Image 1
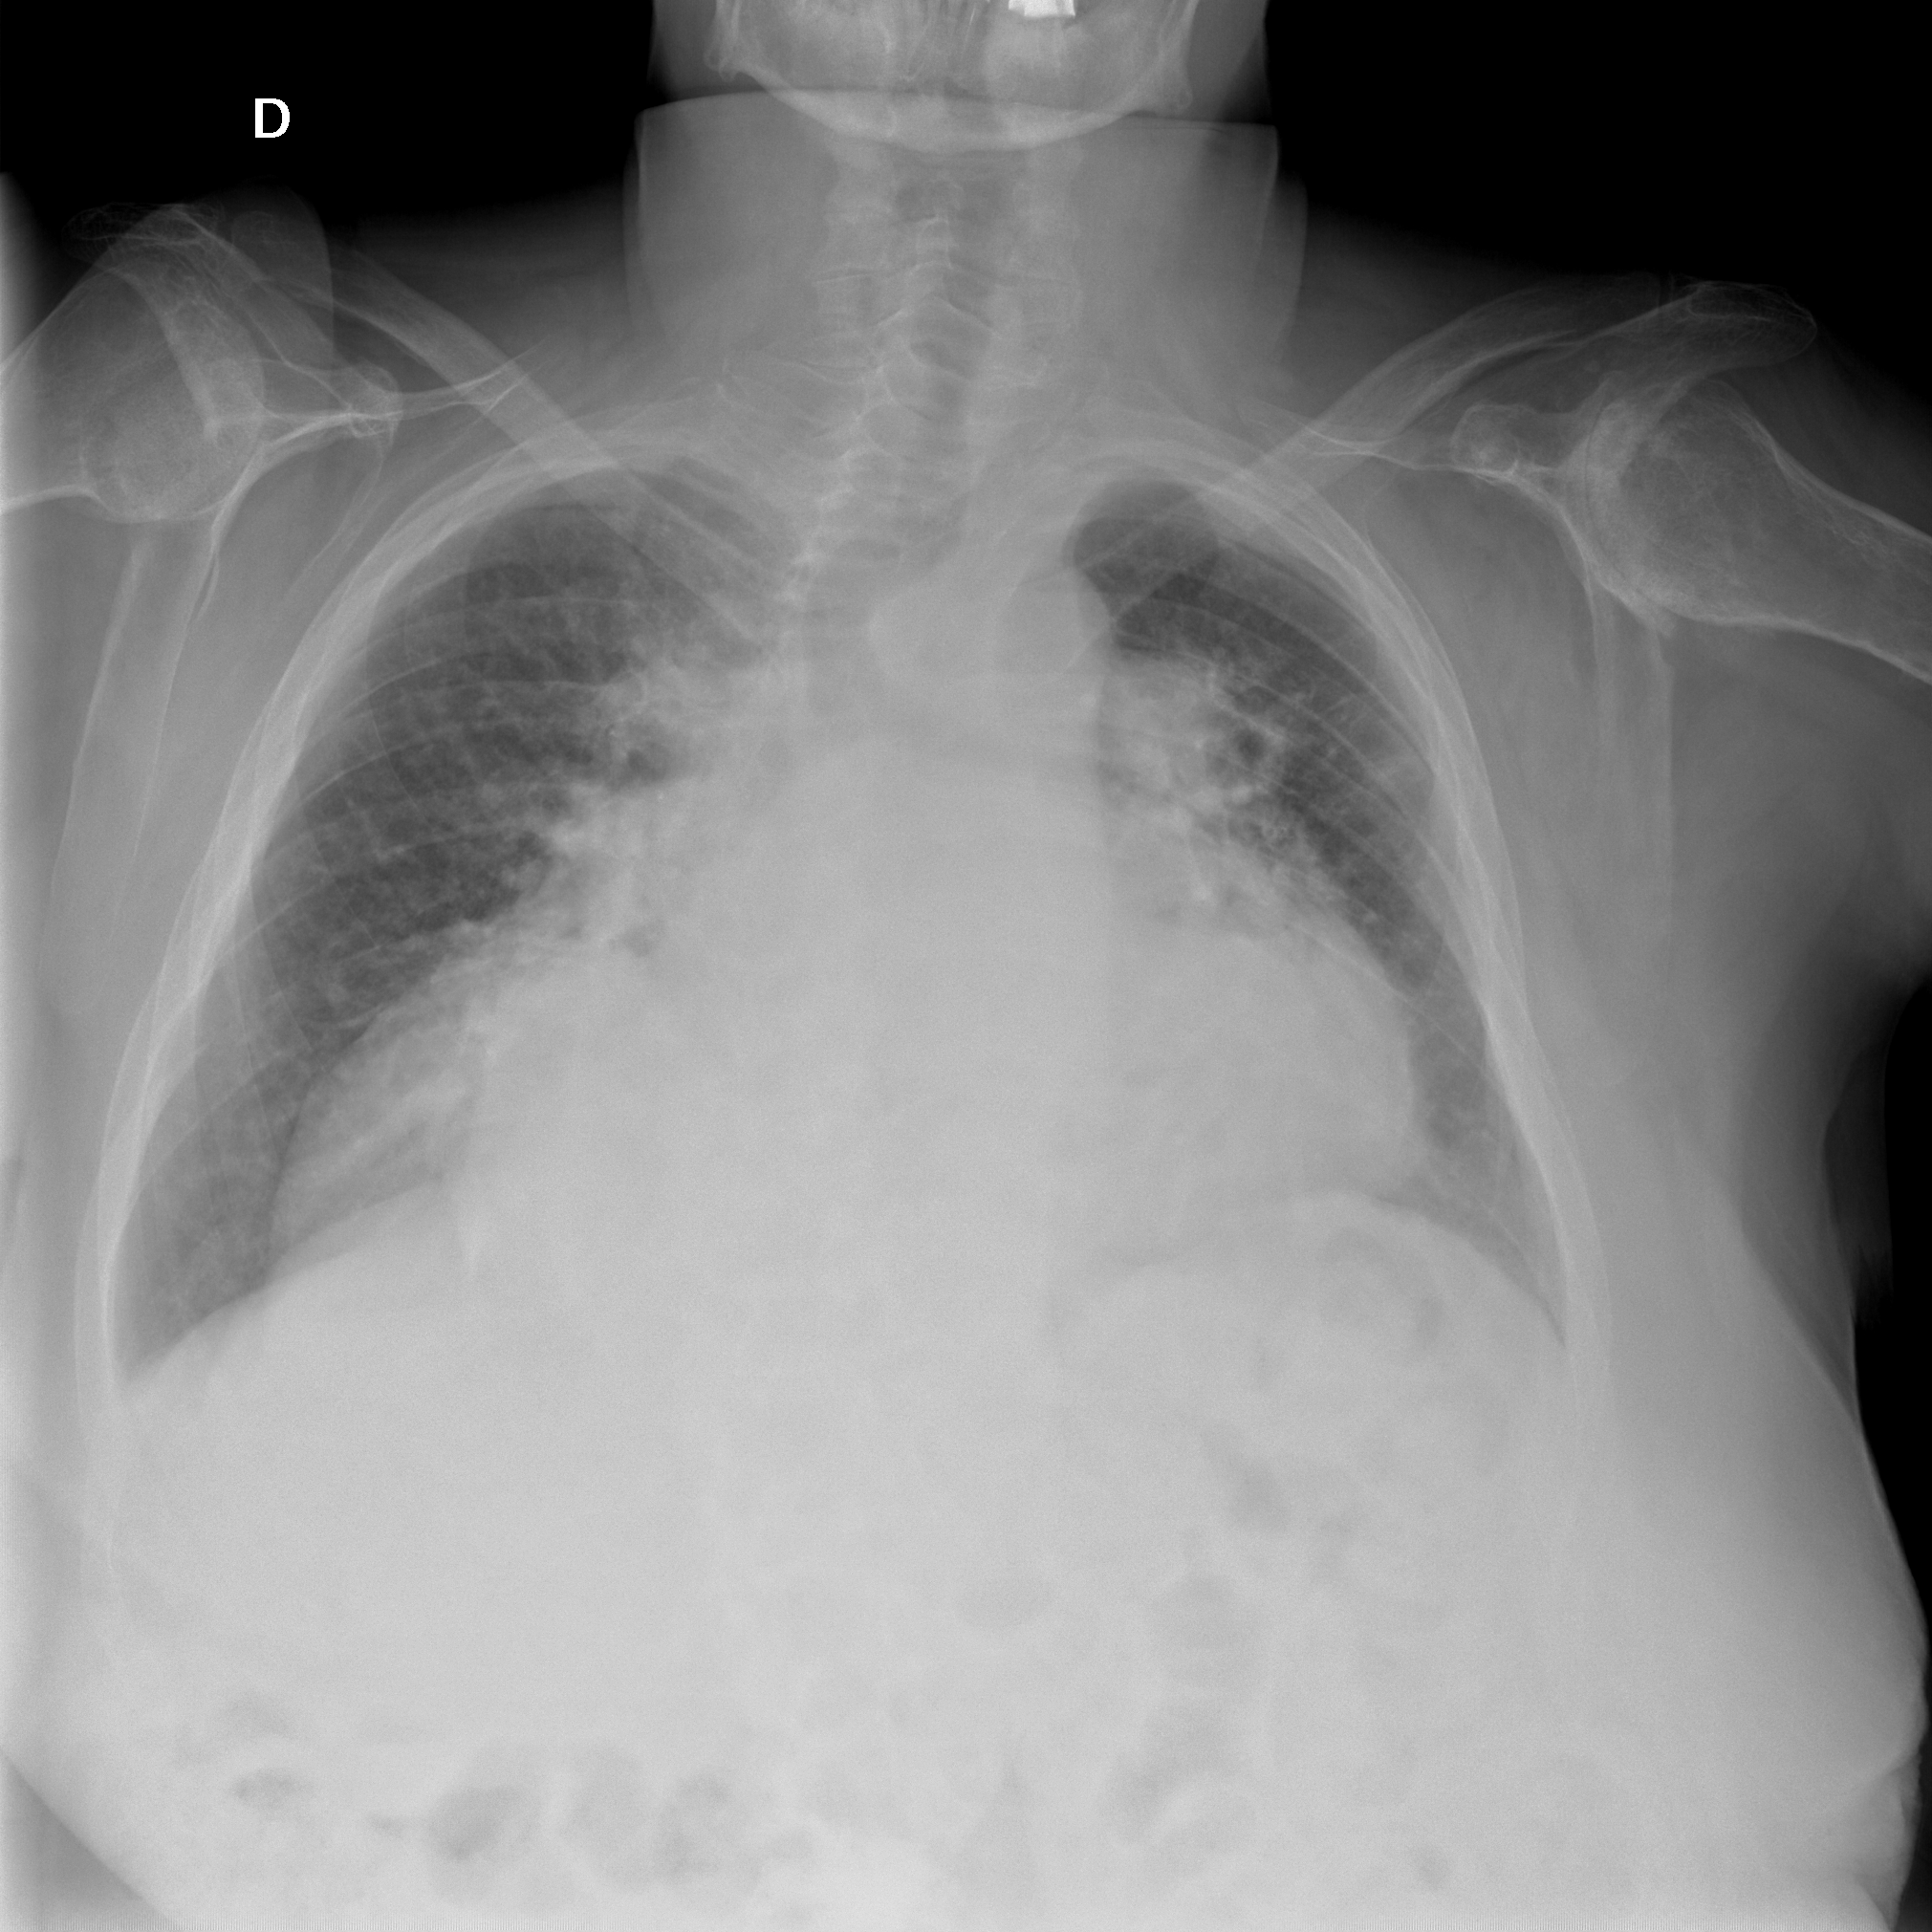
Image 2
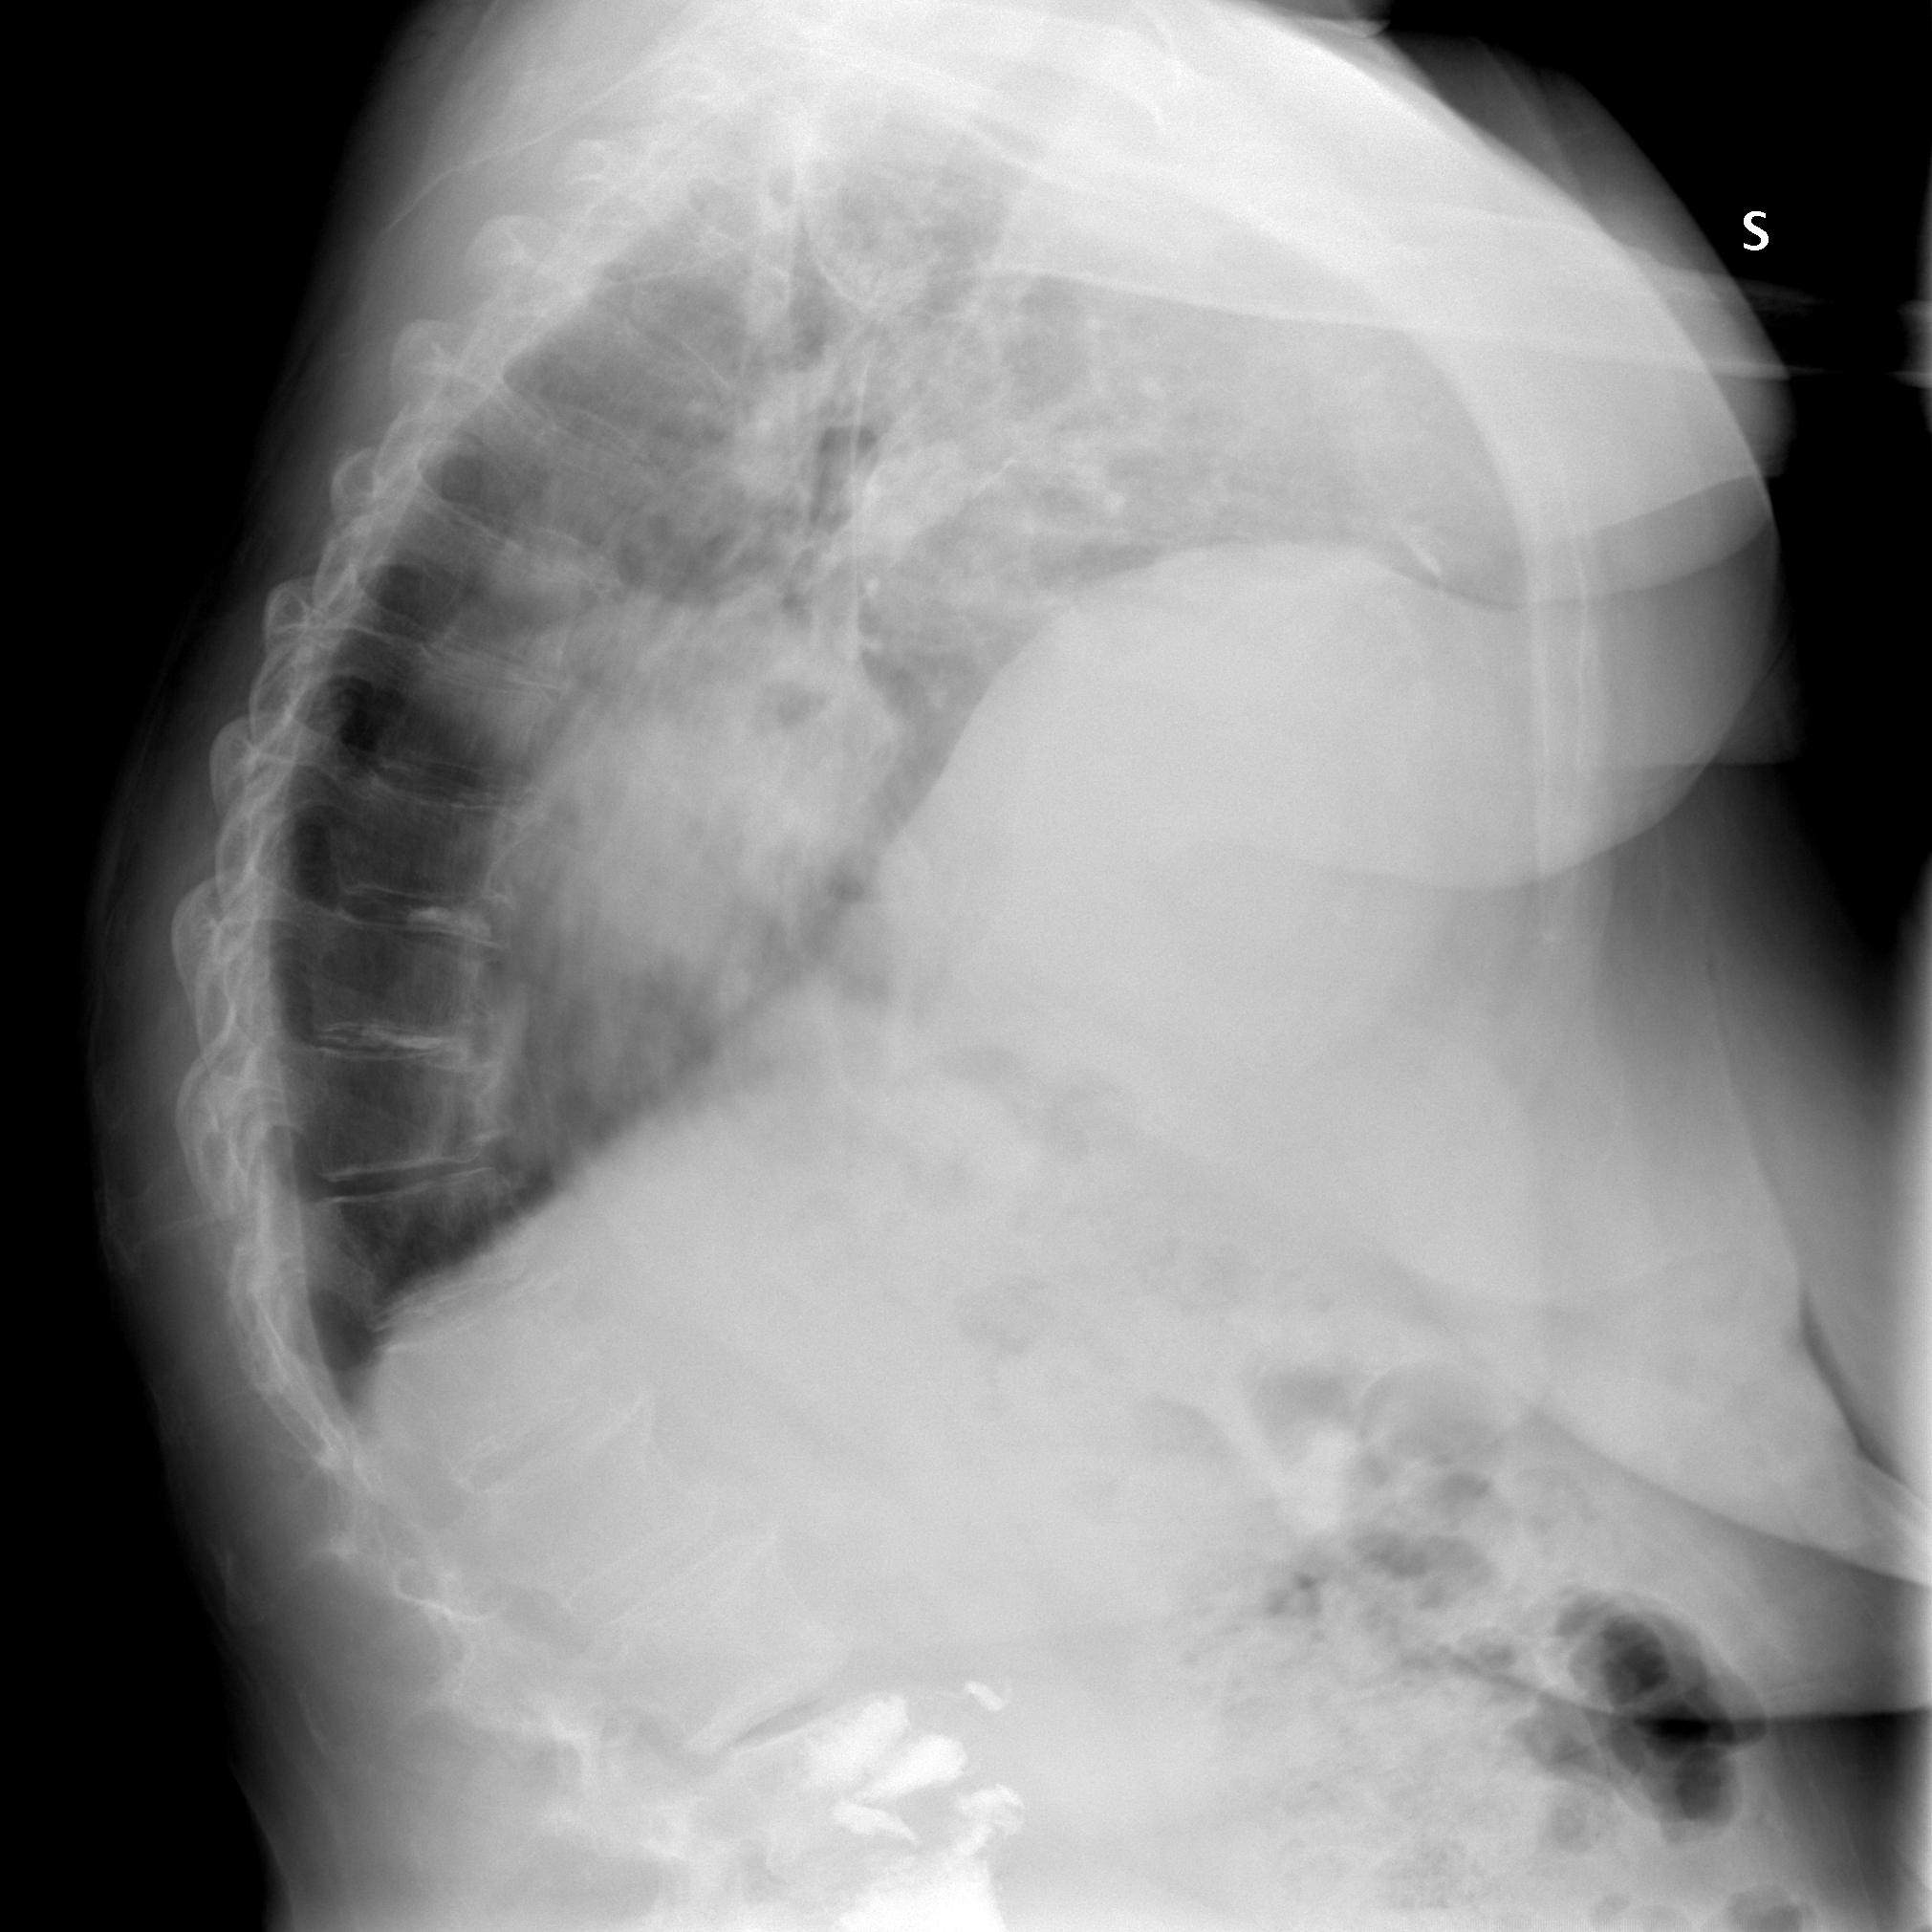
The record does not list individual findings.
Examination: chest radiography. Views: lateral (Image 2).
SARS-CoV-2 swab:
Negative (virus not detected).
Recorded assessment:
Radiological finding recorded.